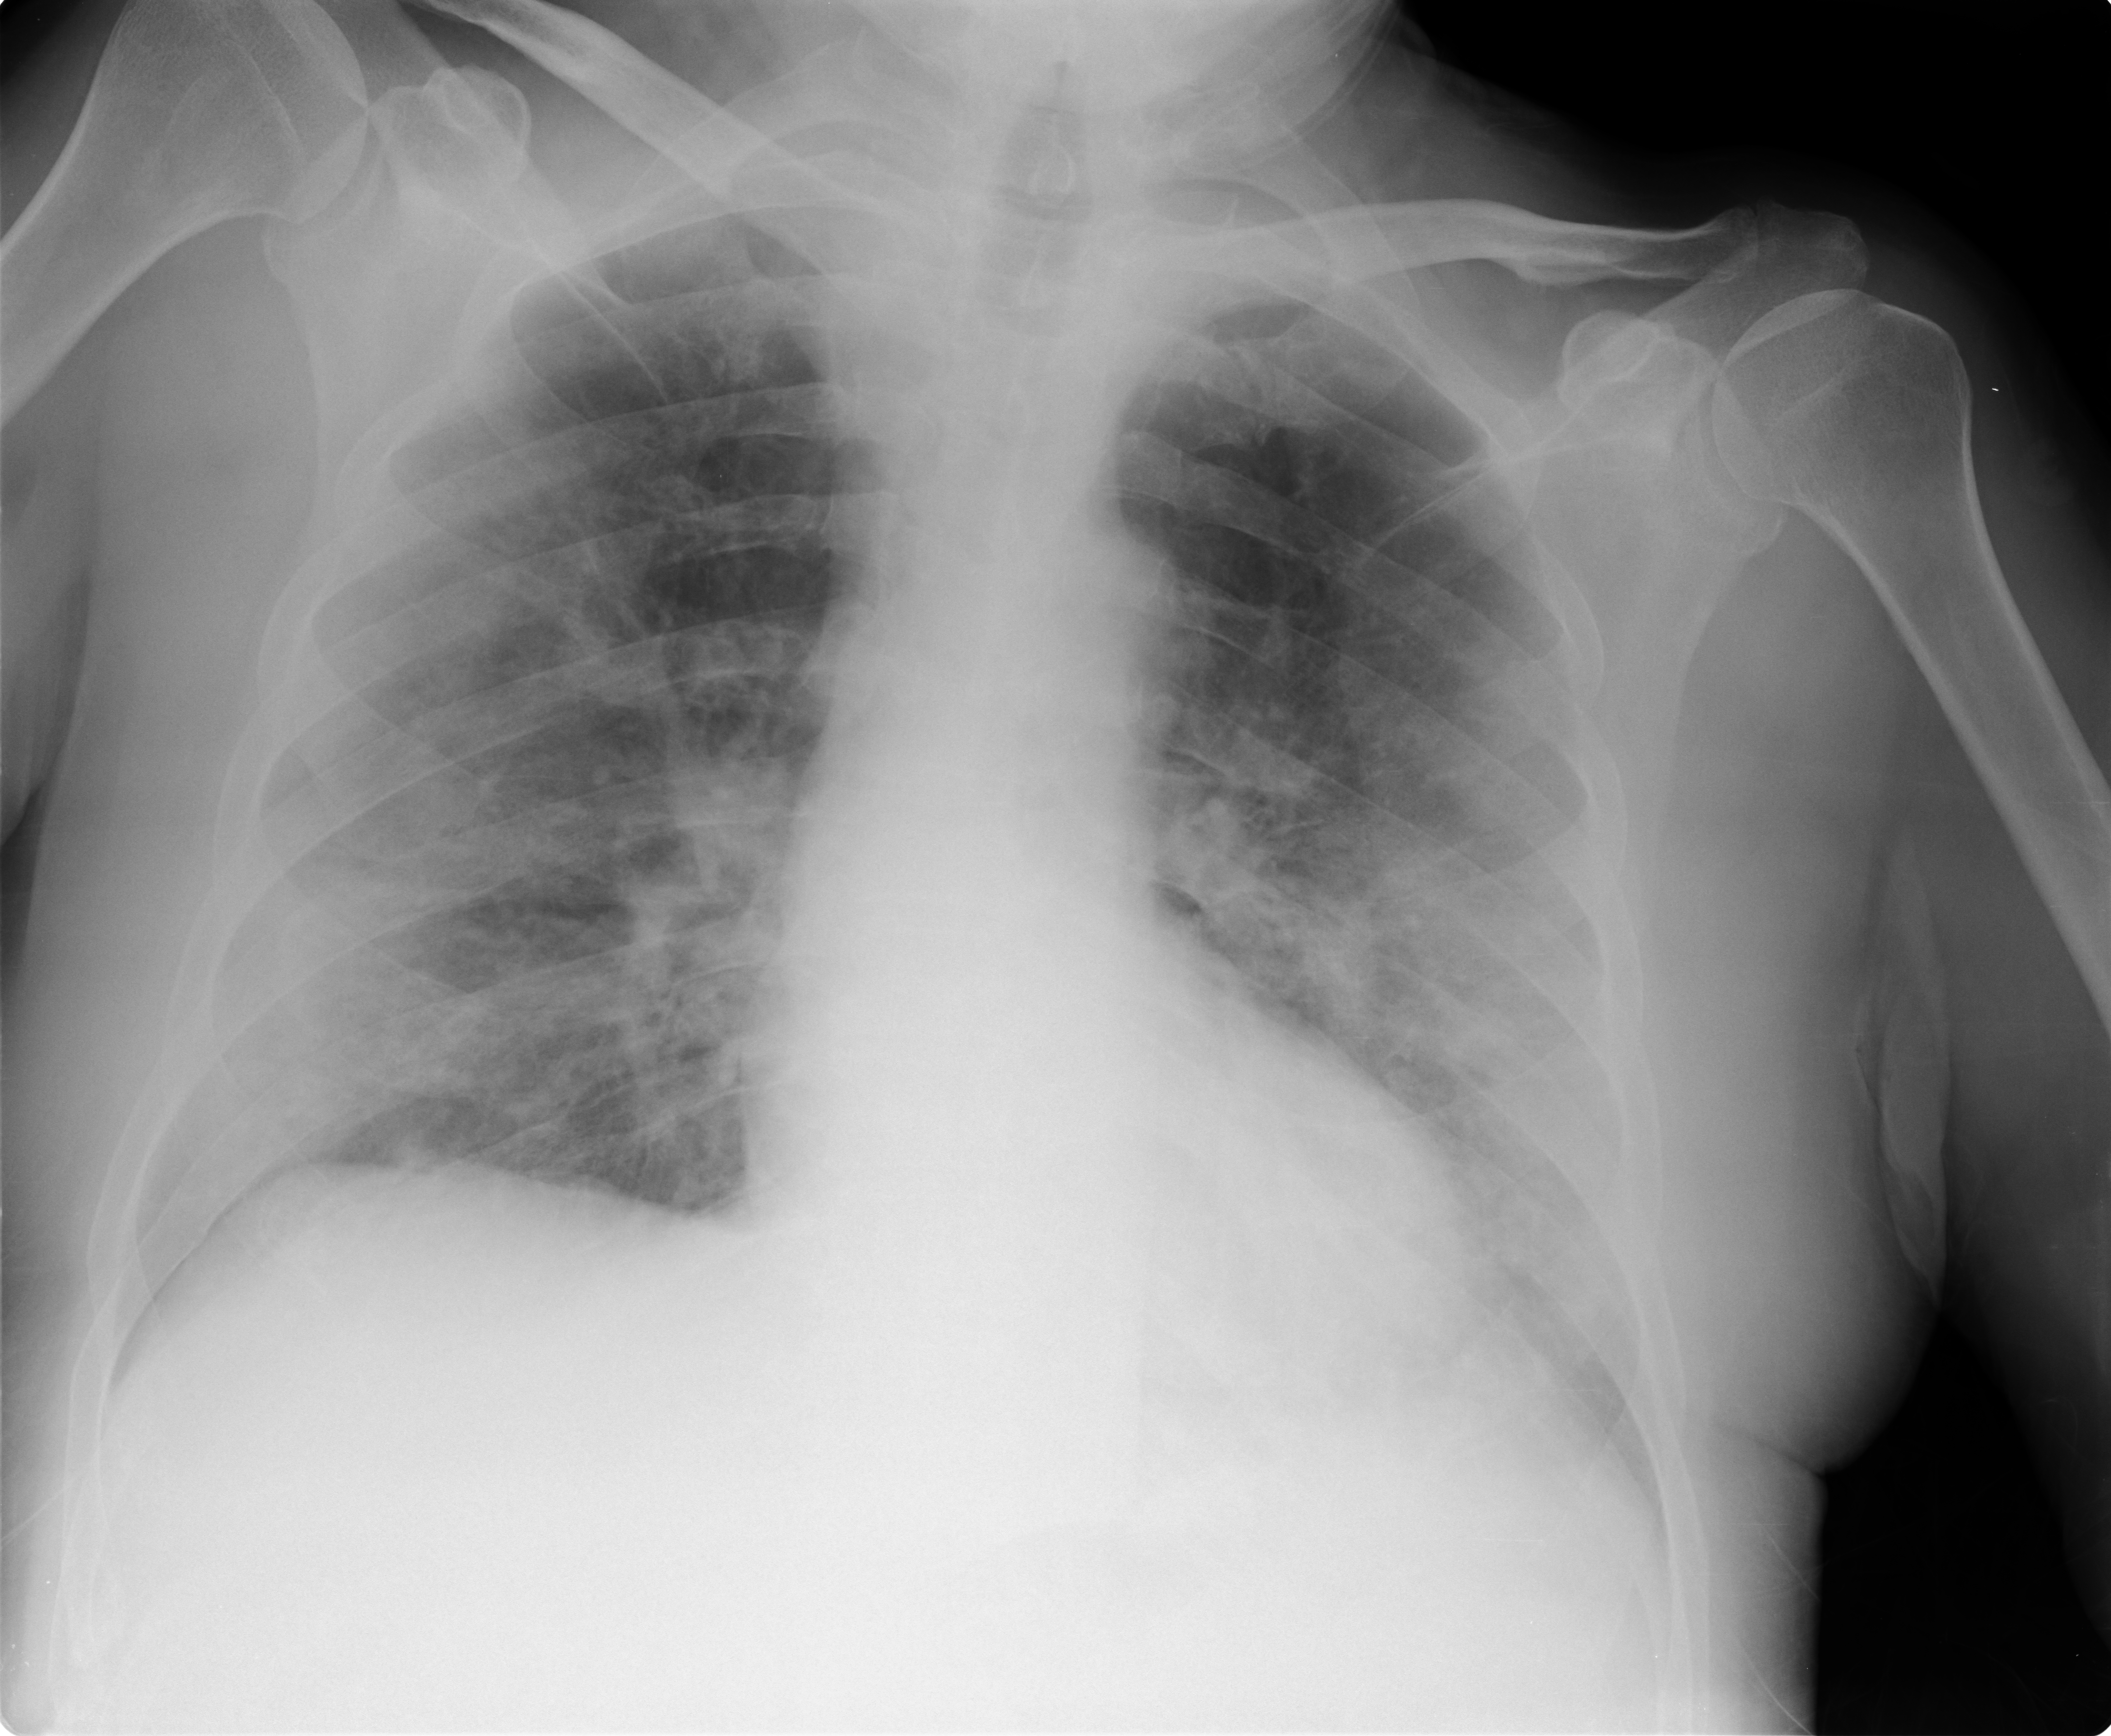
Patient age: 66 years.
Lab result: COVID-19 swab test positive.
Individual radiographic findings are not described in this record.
{
  "exam": "chest radiograph",
  "sex": "male",
  "radiologist_review": "abnormal finding present"
}